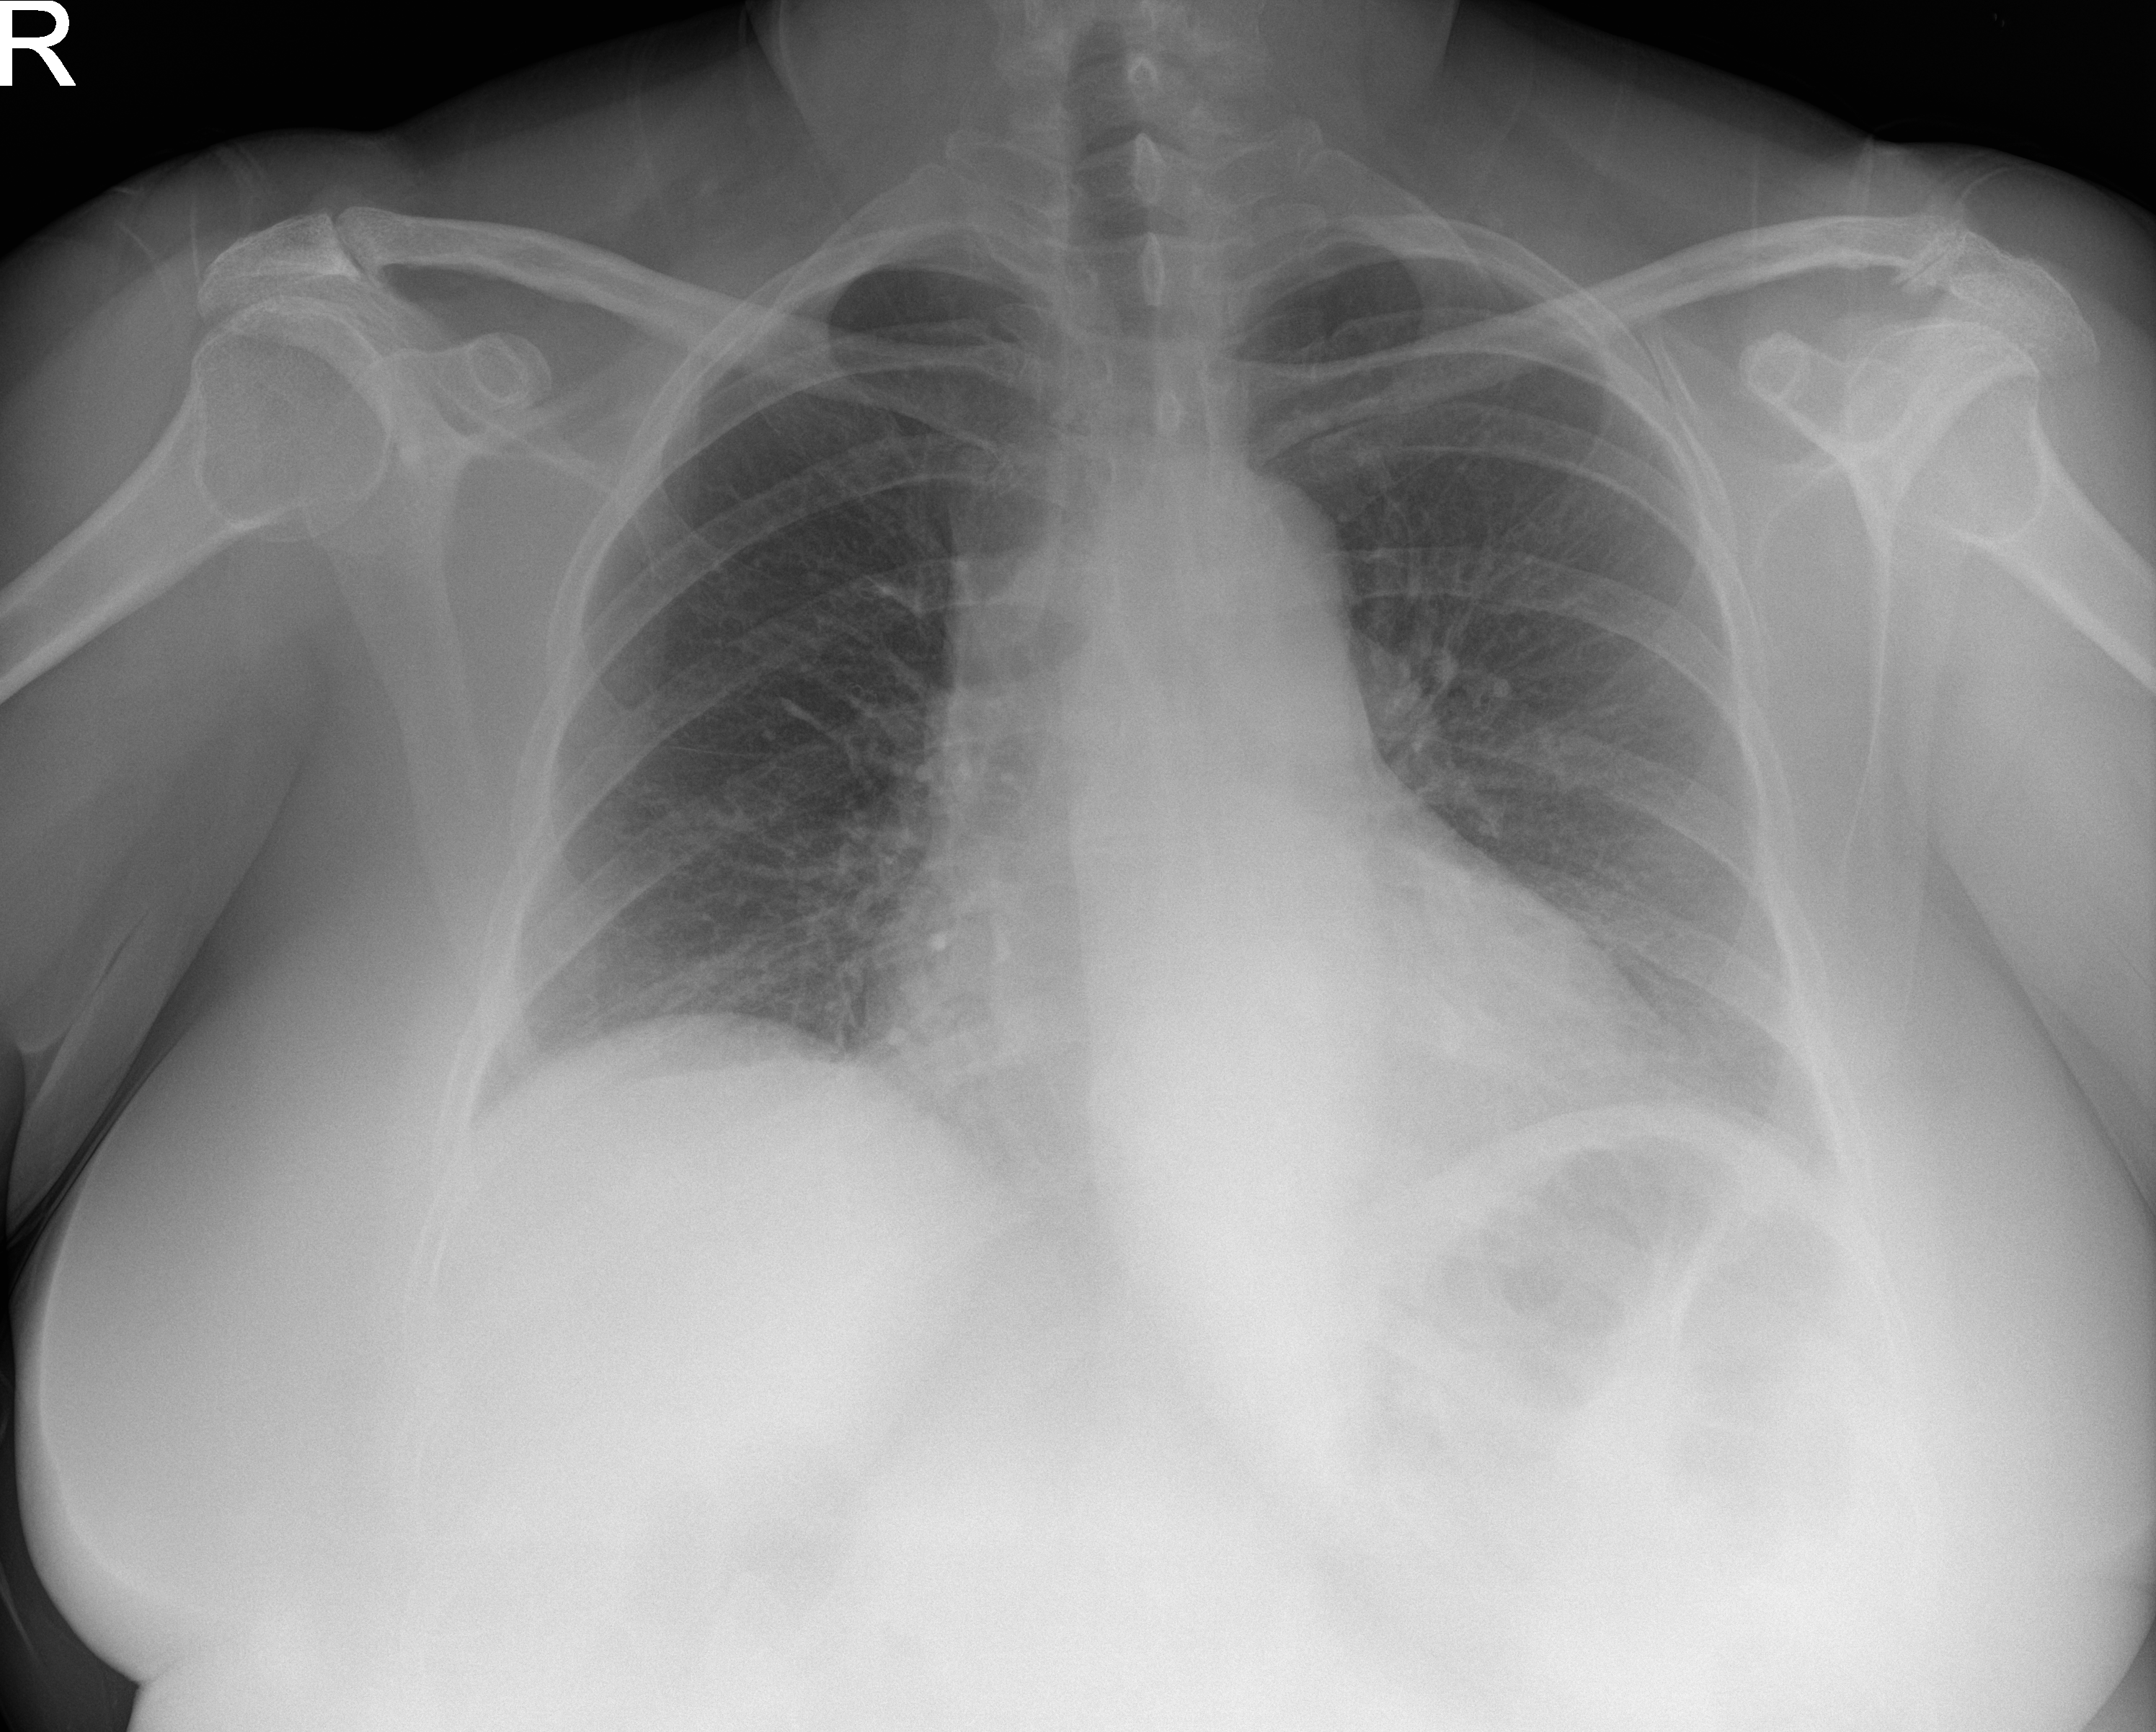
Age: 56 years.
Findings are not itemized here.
{"exam": "chest X-ray", "projection": "posteroanterior (PA)", "sex": "female", "covid19_swab": "negative (virus not detected)"}